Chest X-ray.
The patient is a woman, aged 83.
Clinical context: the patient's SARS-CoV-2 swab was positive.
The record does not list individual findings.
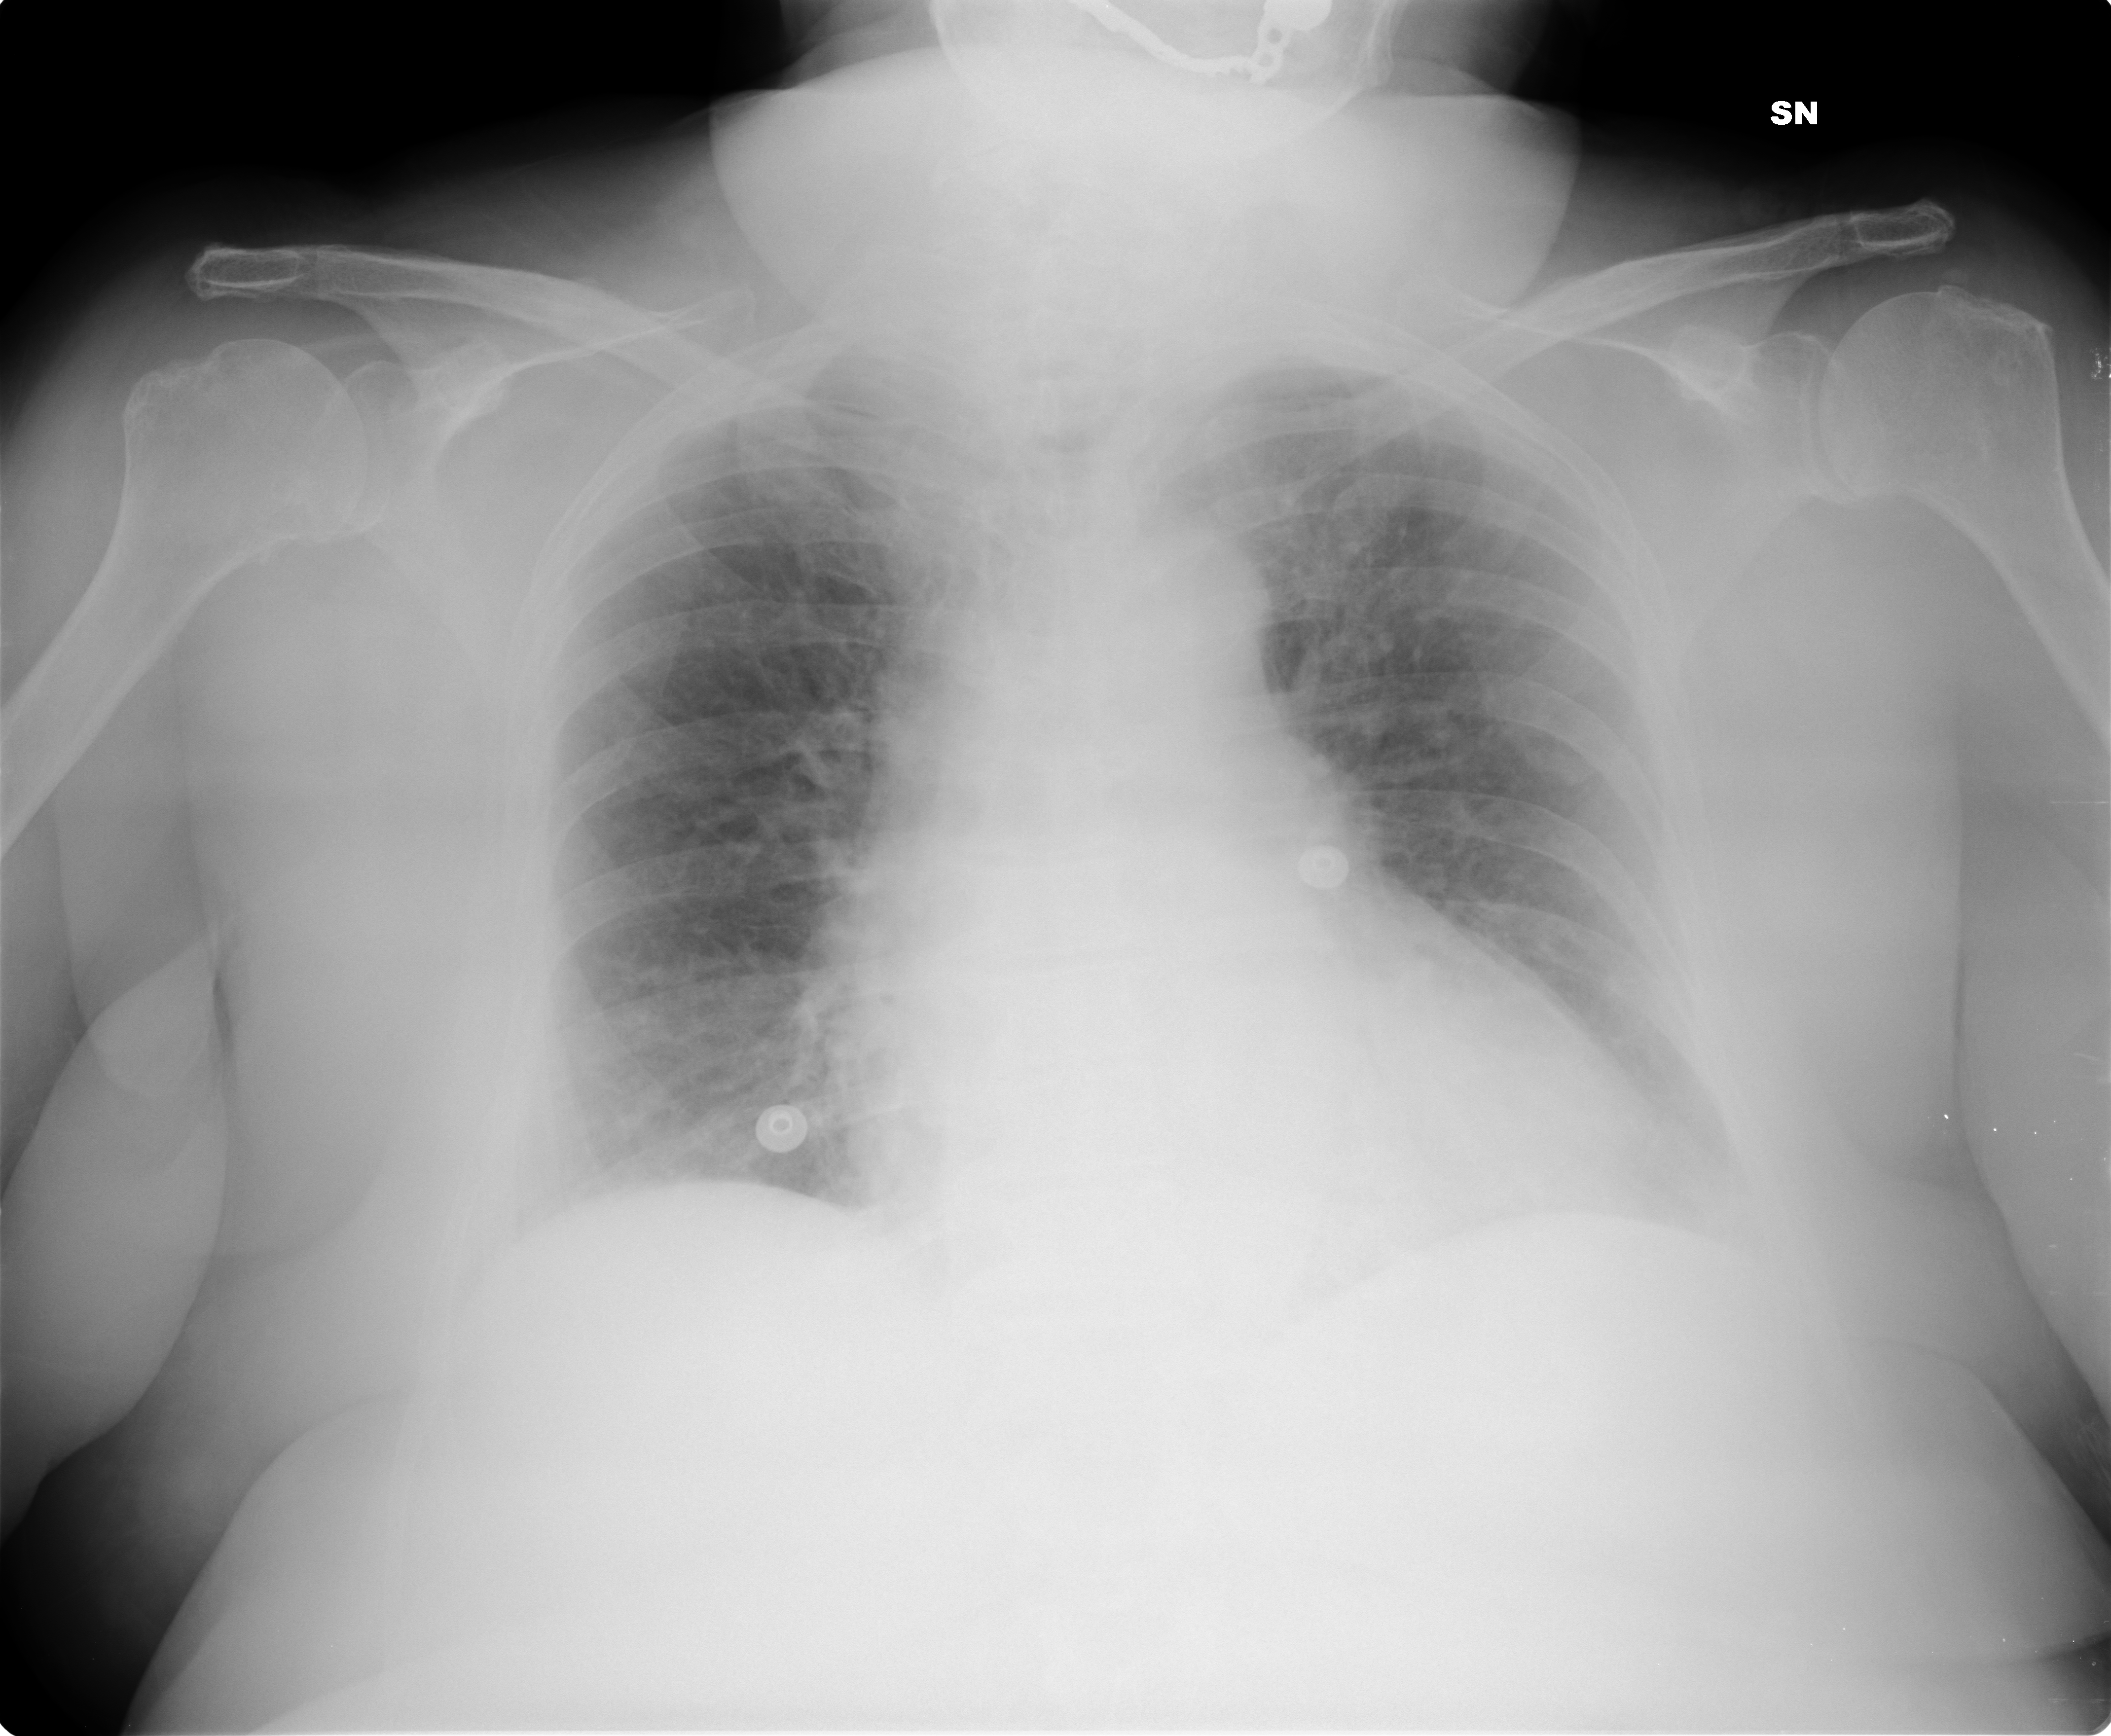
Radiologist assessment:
No apparent lung abnormality.